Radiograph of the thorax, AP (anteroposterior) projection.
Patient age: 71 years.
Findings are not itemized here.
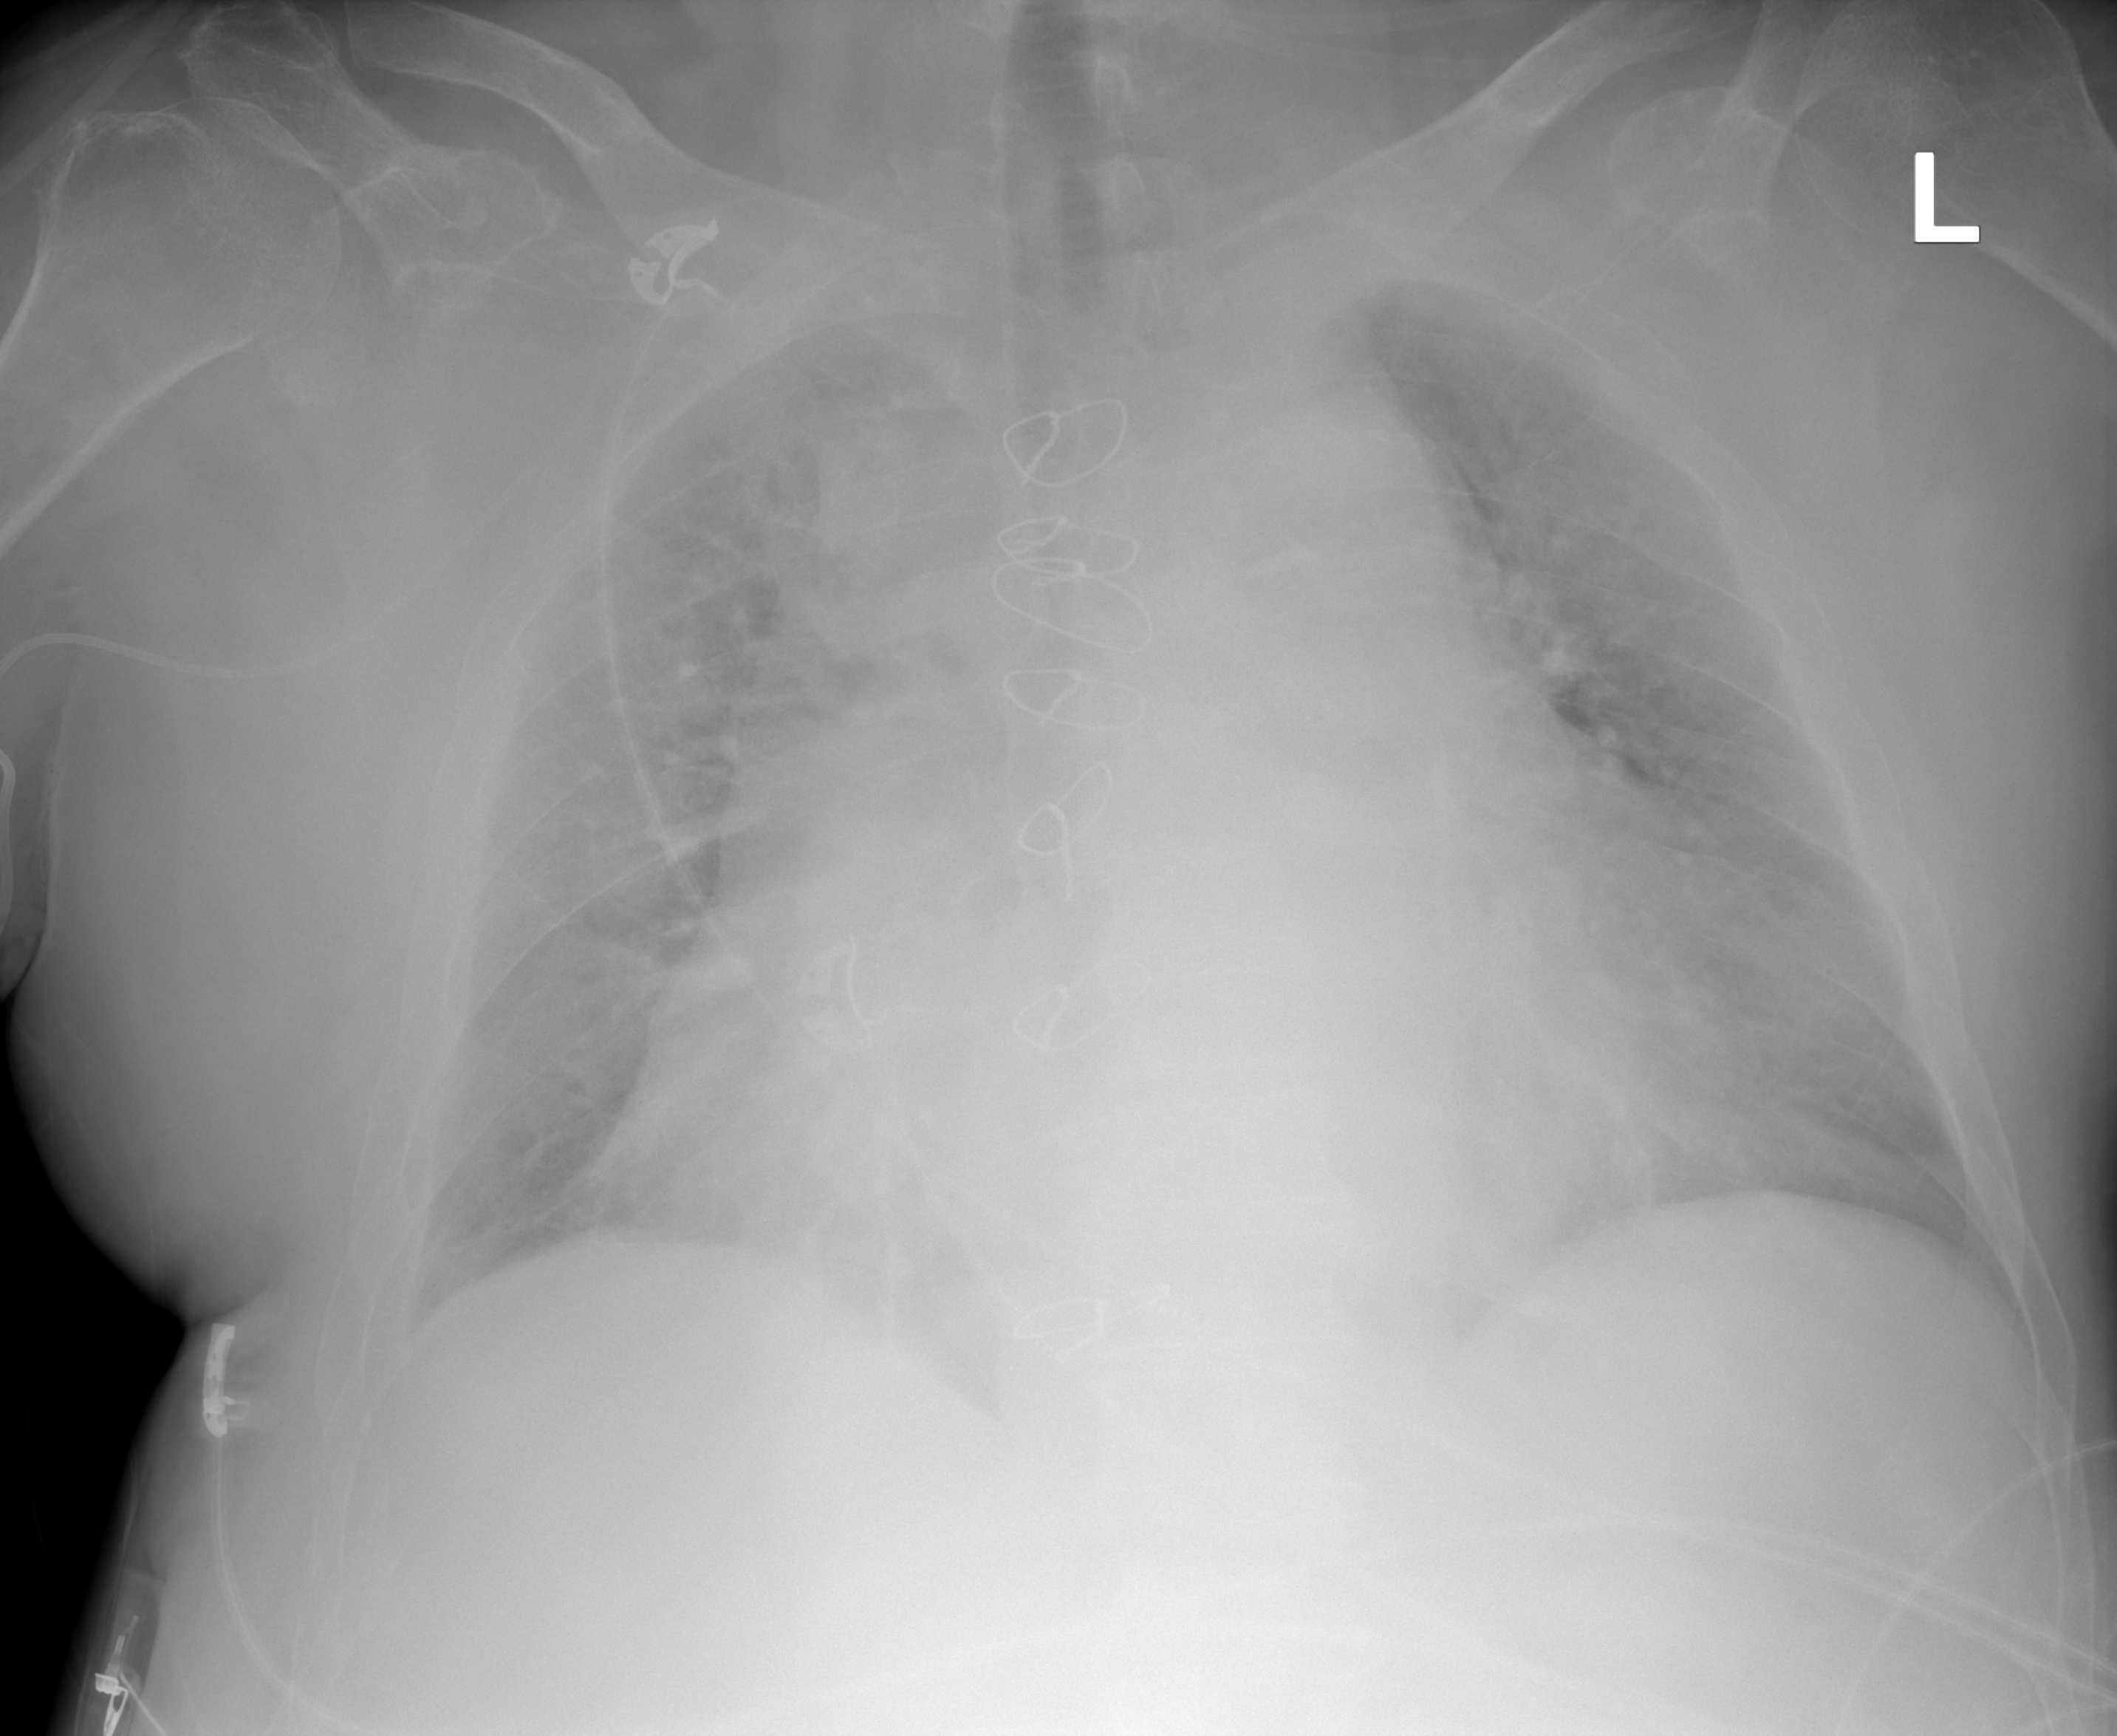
{
  "sex": "male",
  "covid19_swab": "positive (virus detected)"
}